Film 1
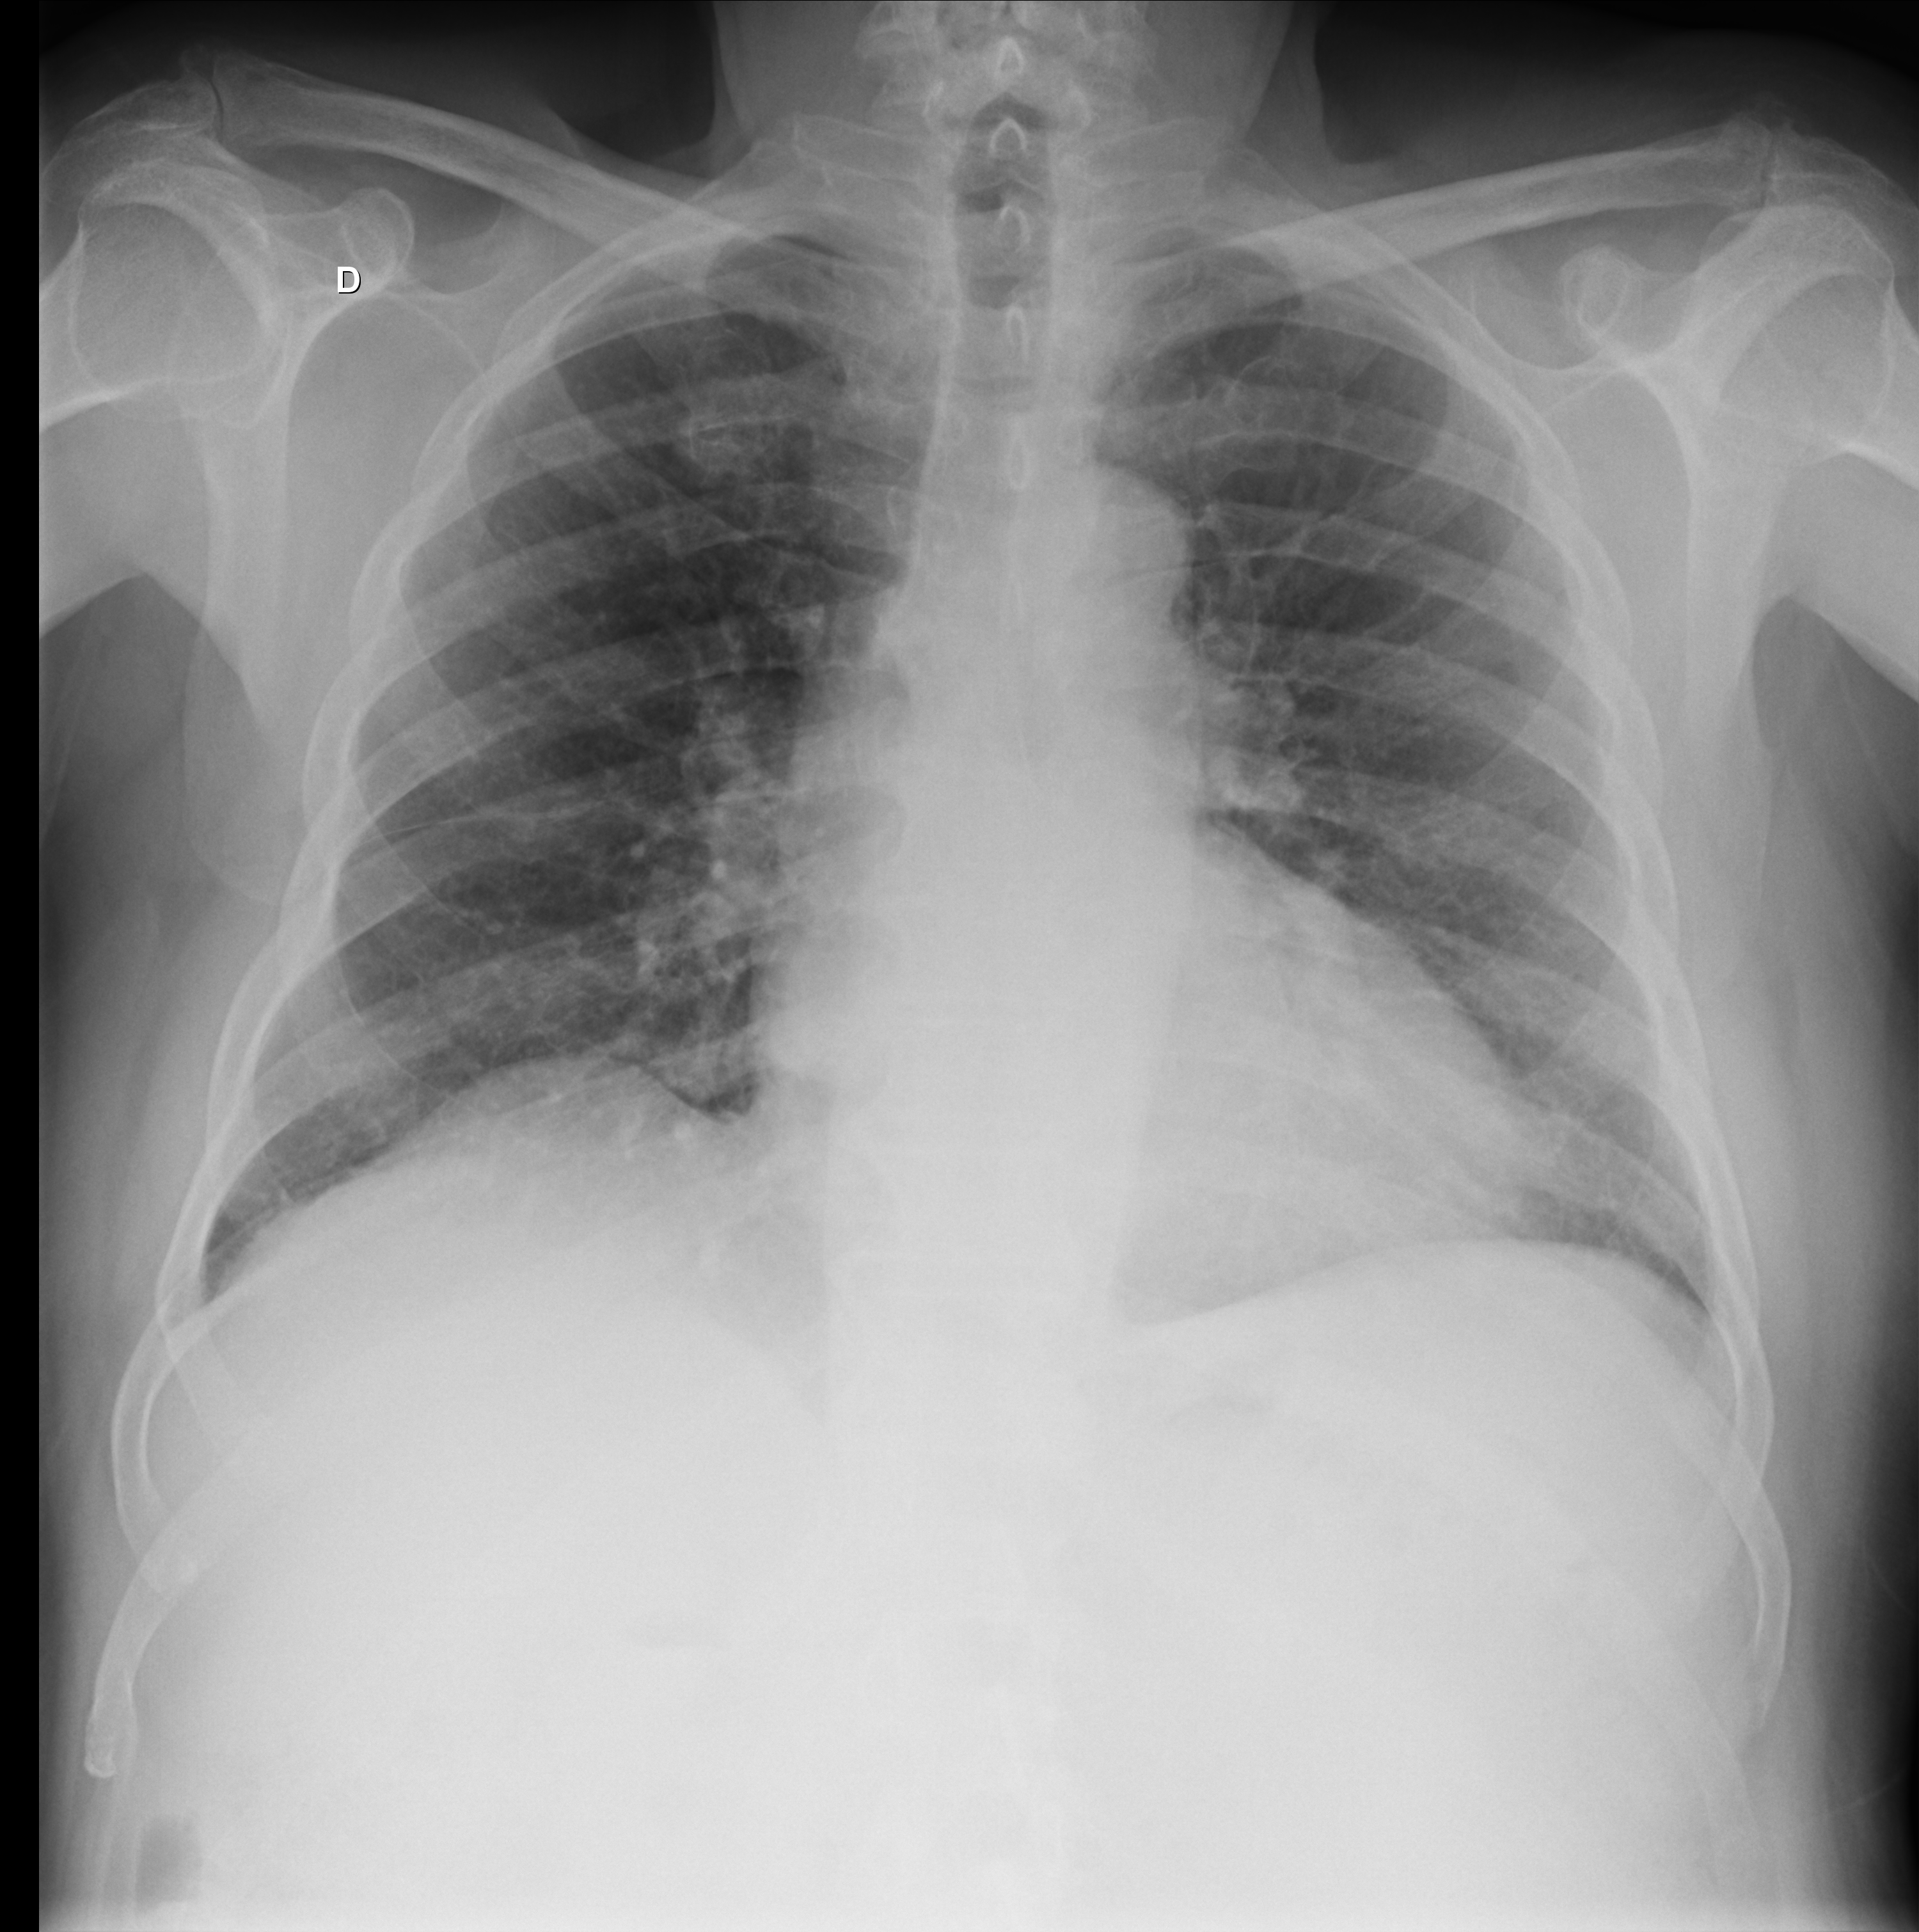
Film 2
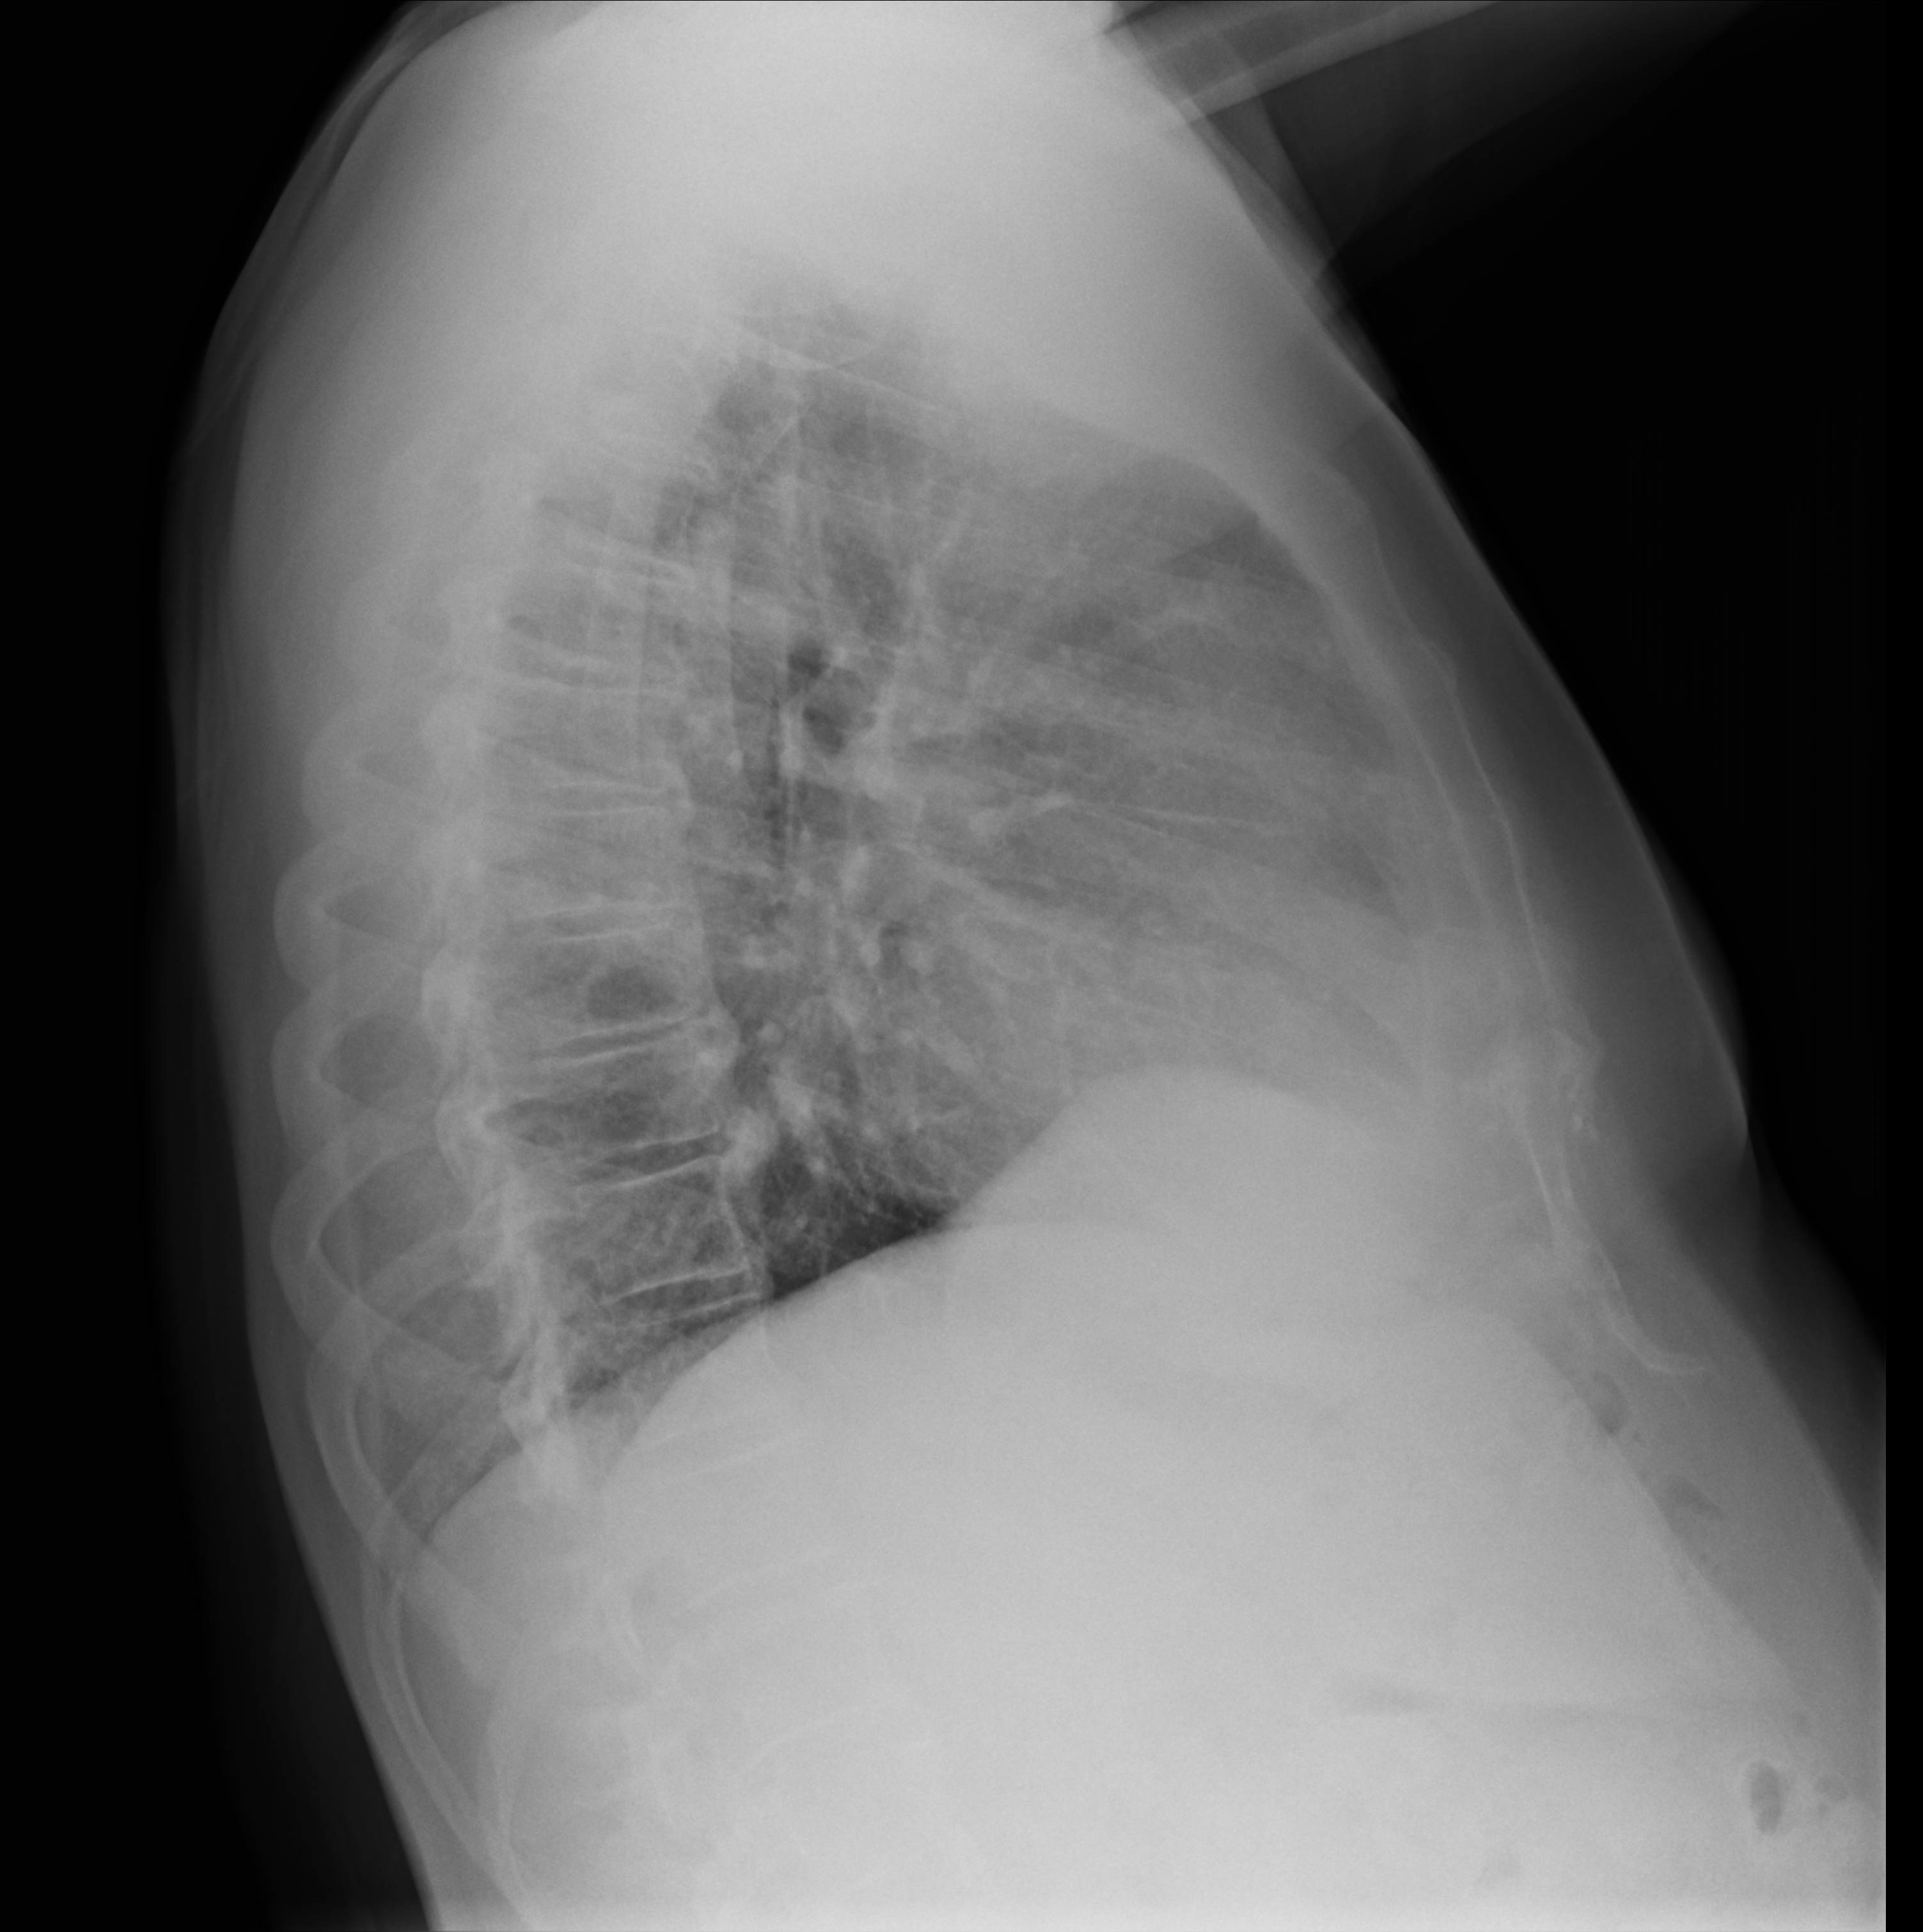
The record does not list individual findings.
{"exam": "chest radiograph", "projection": "PA (Film 1), lateral (Film 2)", "covid19_swab": "negative (virus not detected)", "recorded_assessment": "abnormal finding present"}